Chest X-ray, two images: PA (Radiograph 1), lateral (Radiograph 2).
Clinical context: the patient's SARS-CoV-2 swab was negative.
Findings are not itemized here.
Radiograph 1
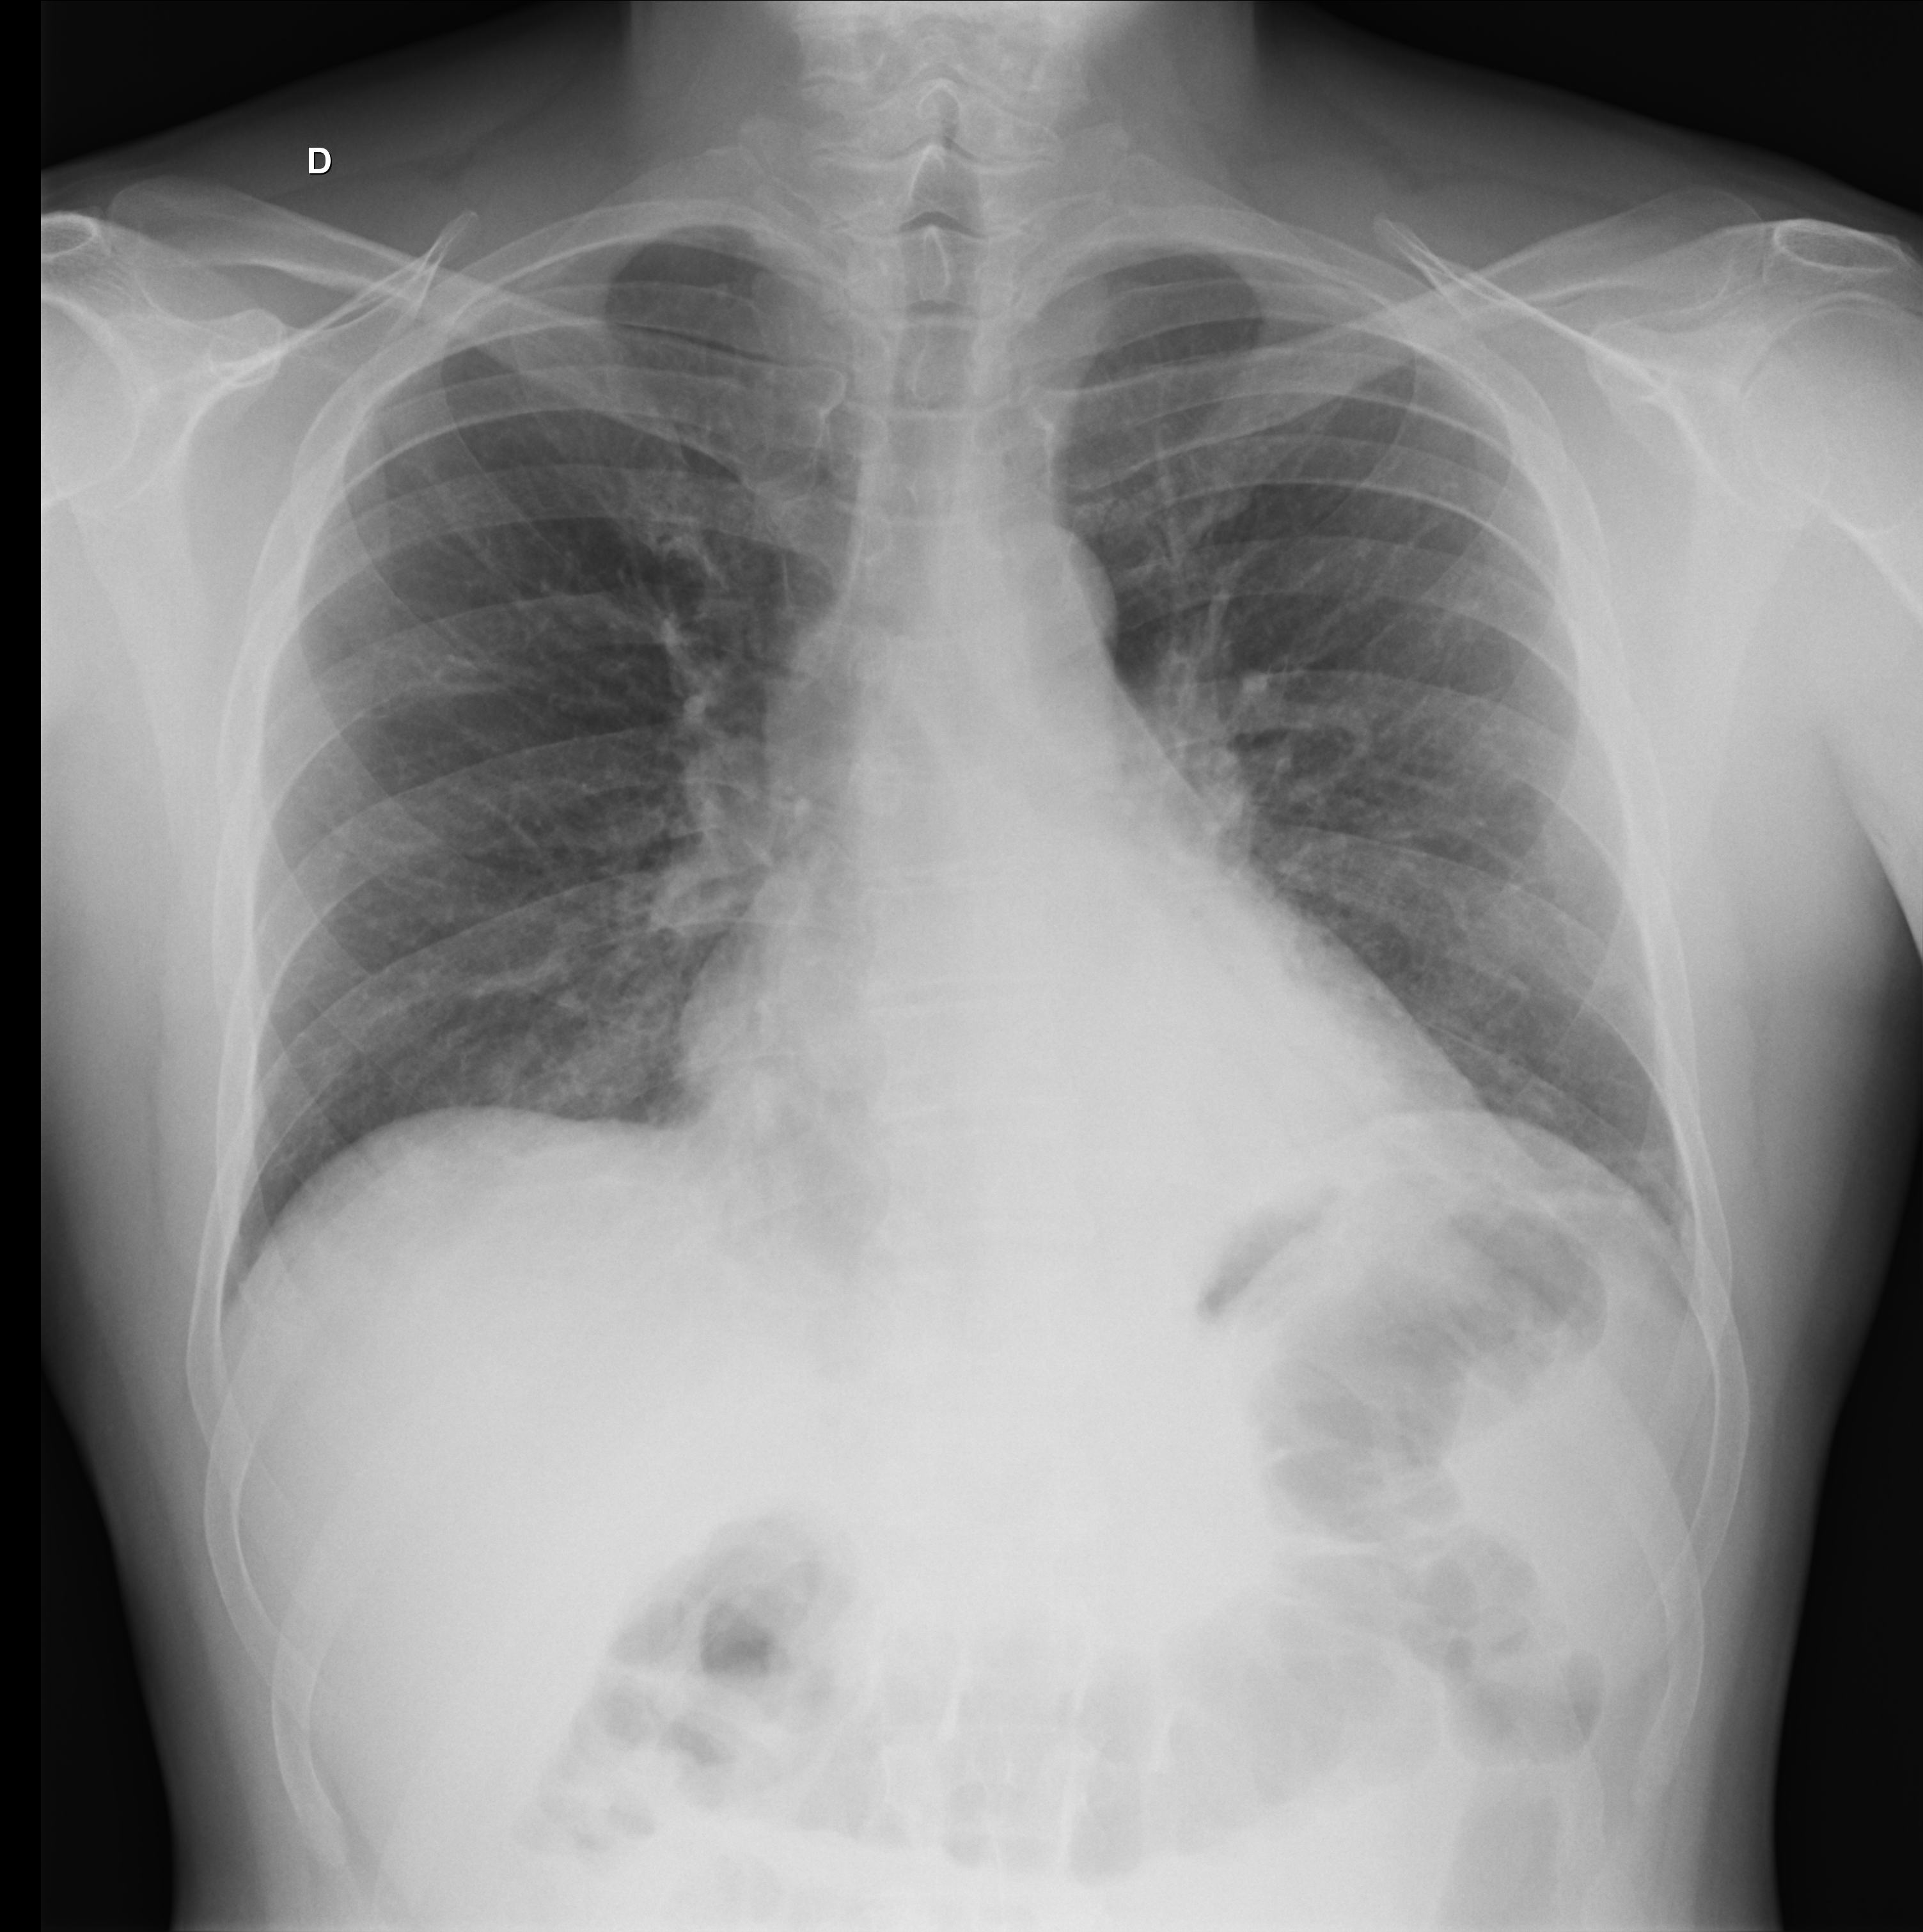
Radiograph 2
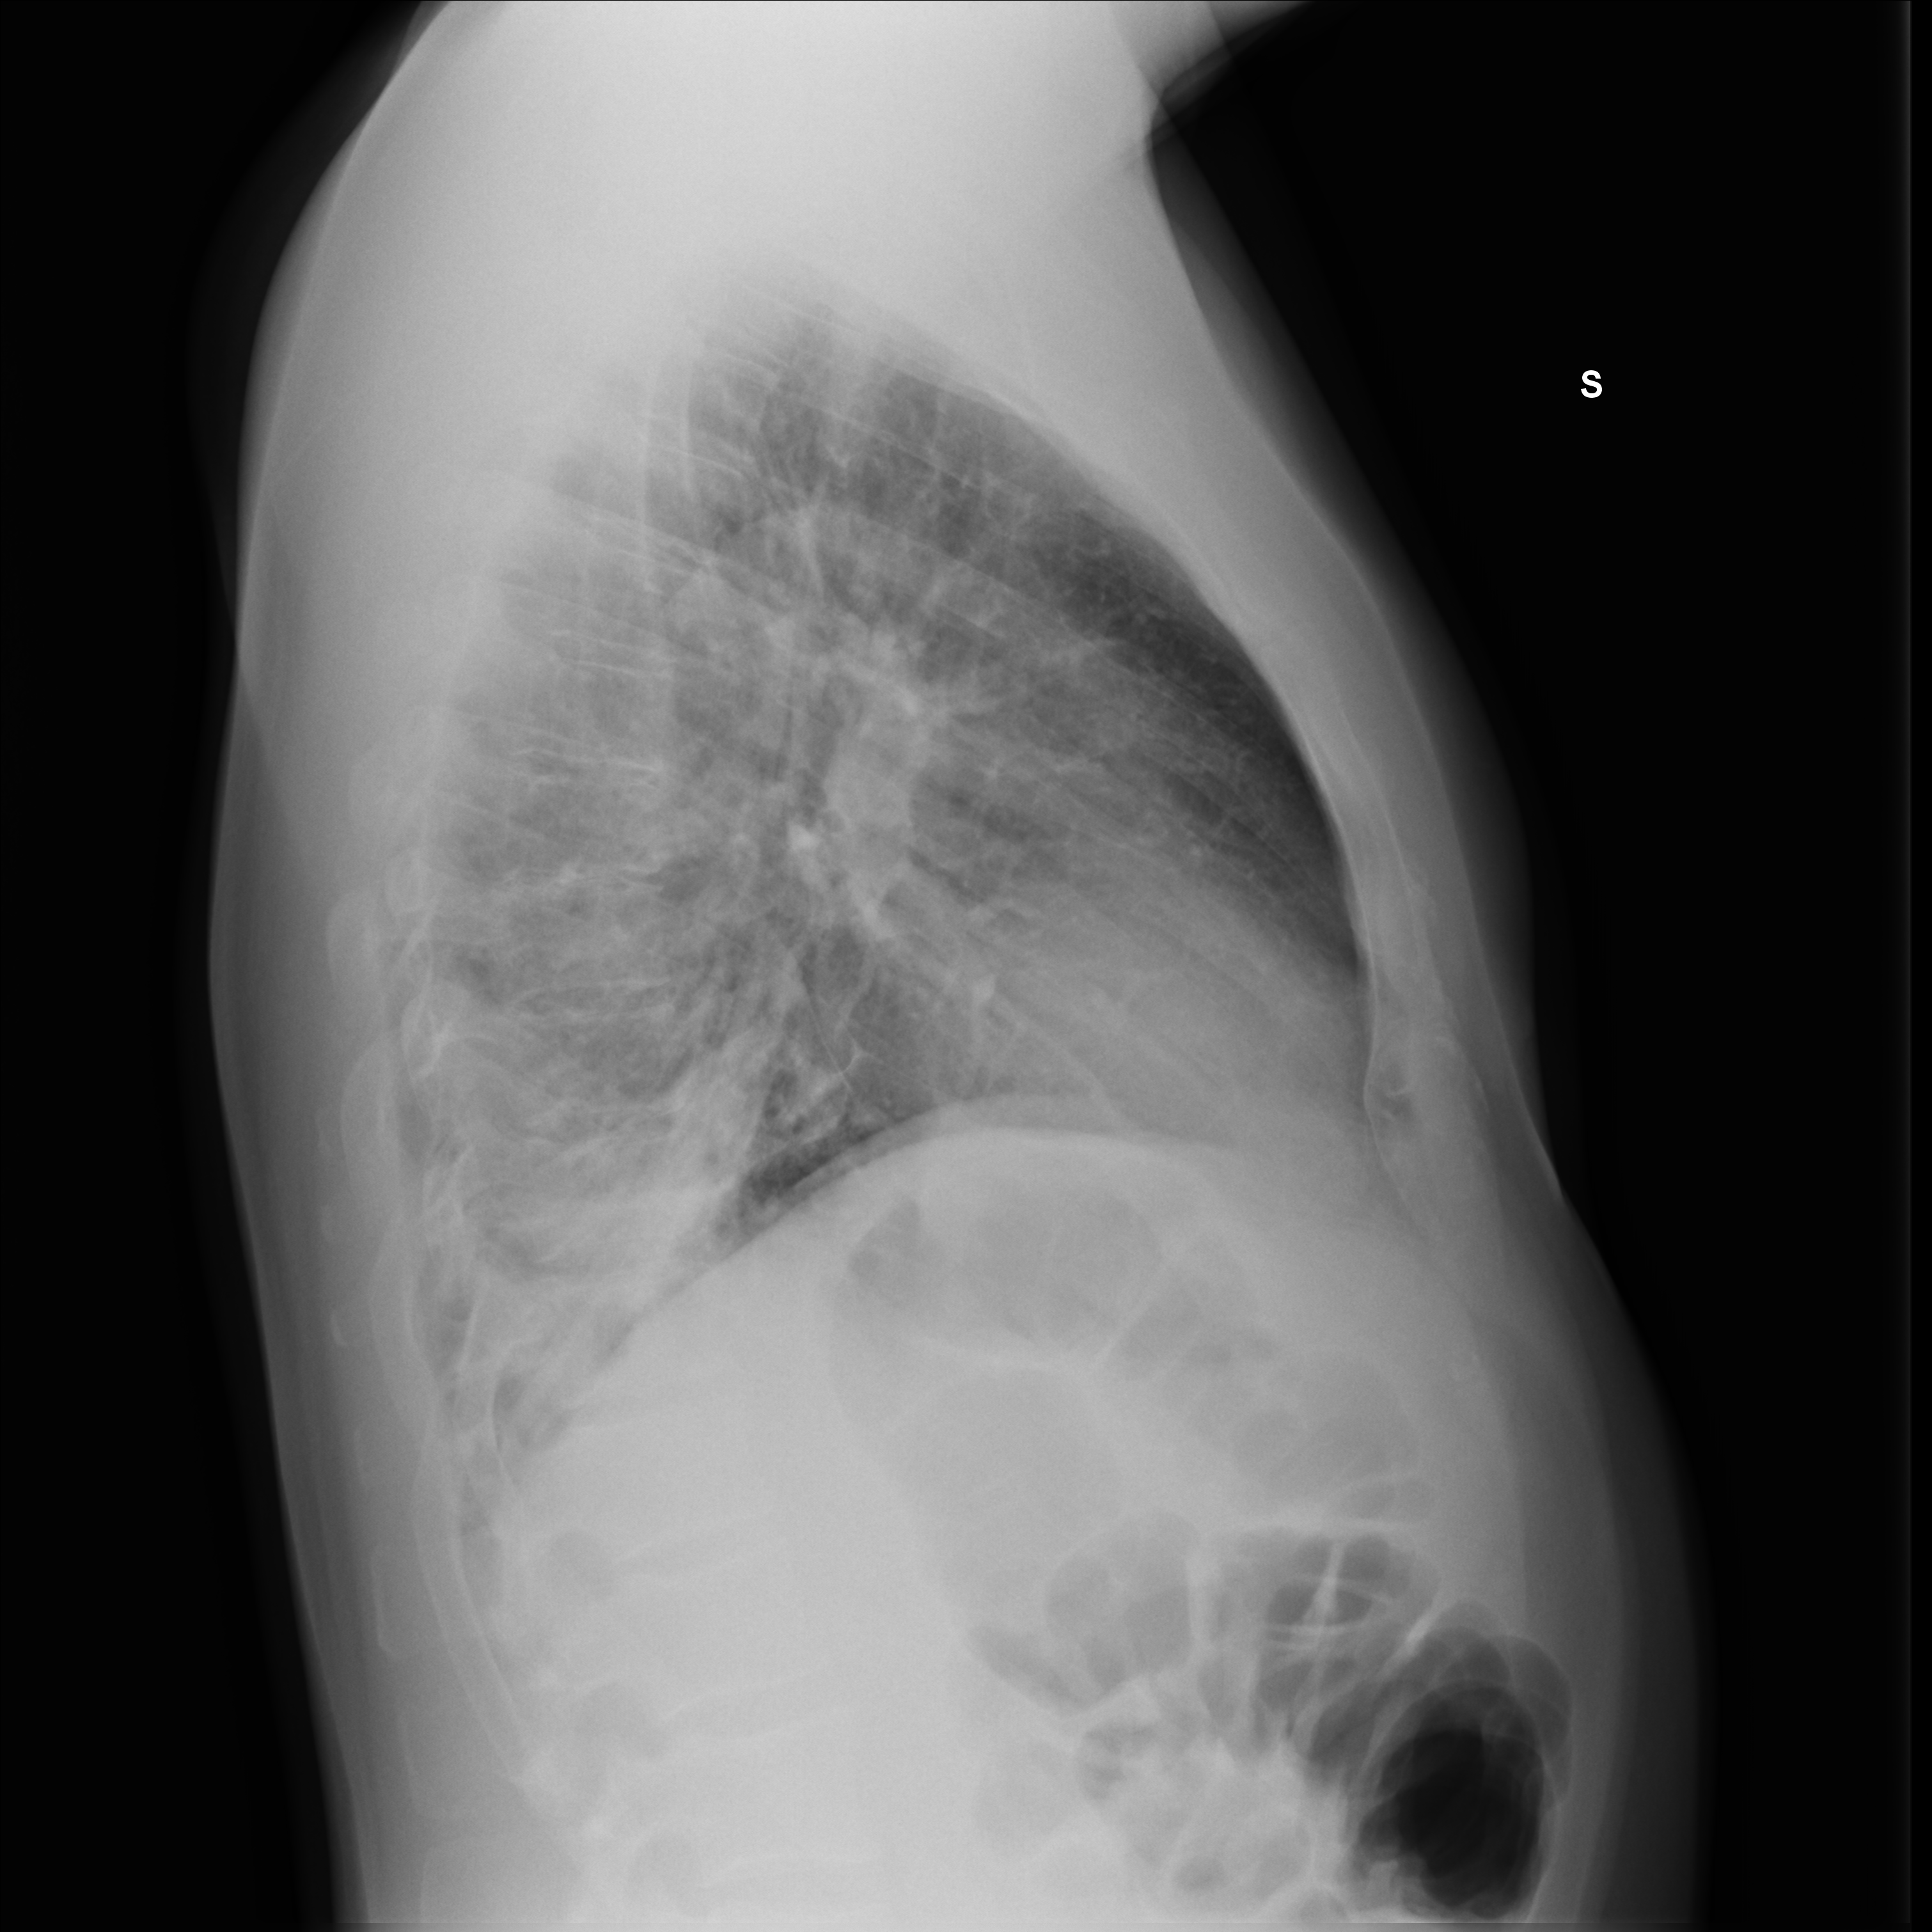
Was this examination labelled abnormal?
Yes. At least one radiological finding was recorded.